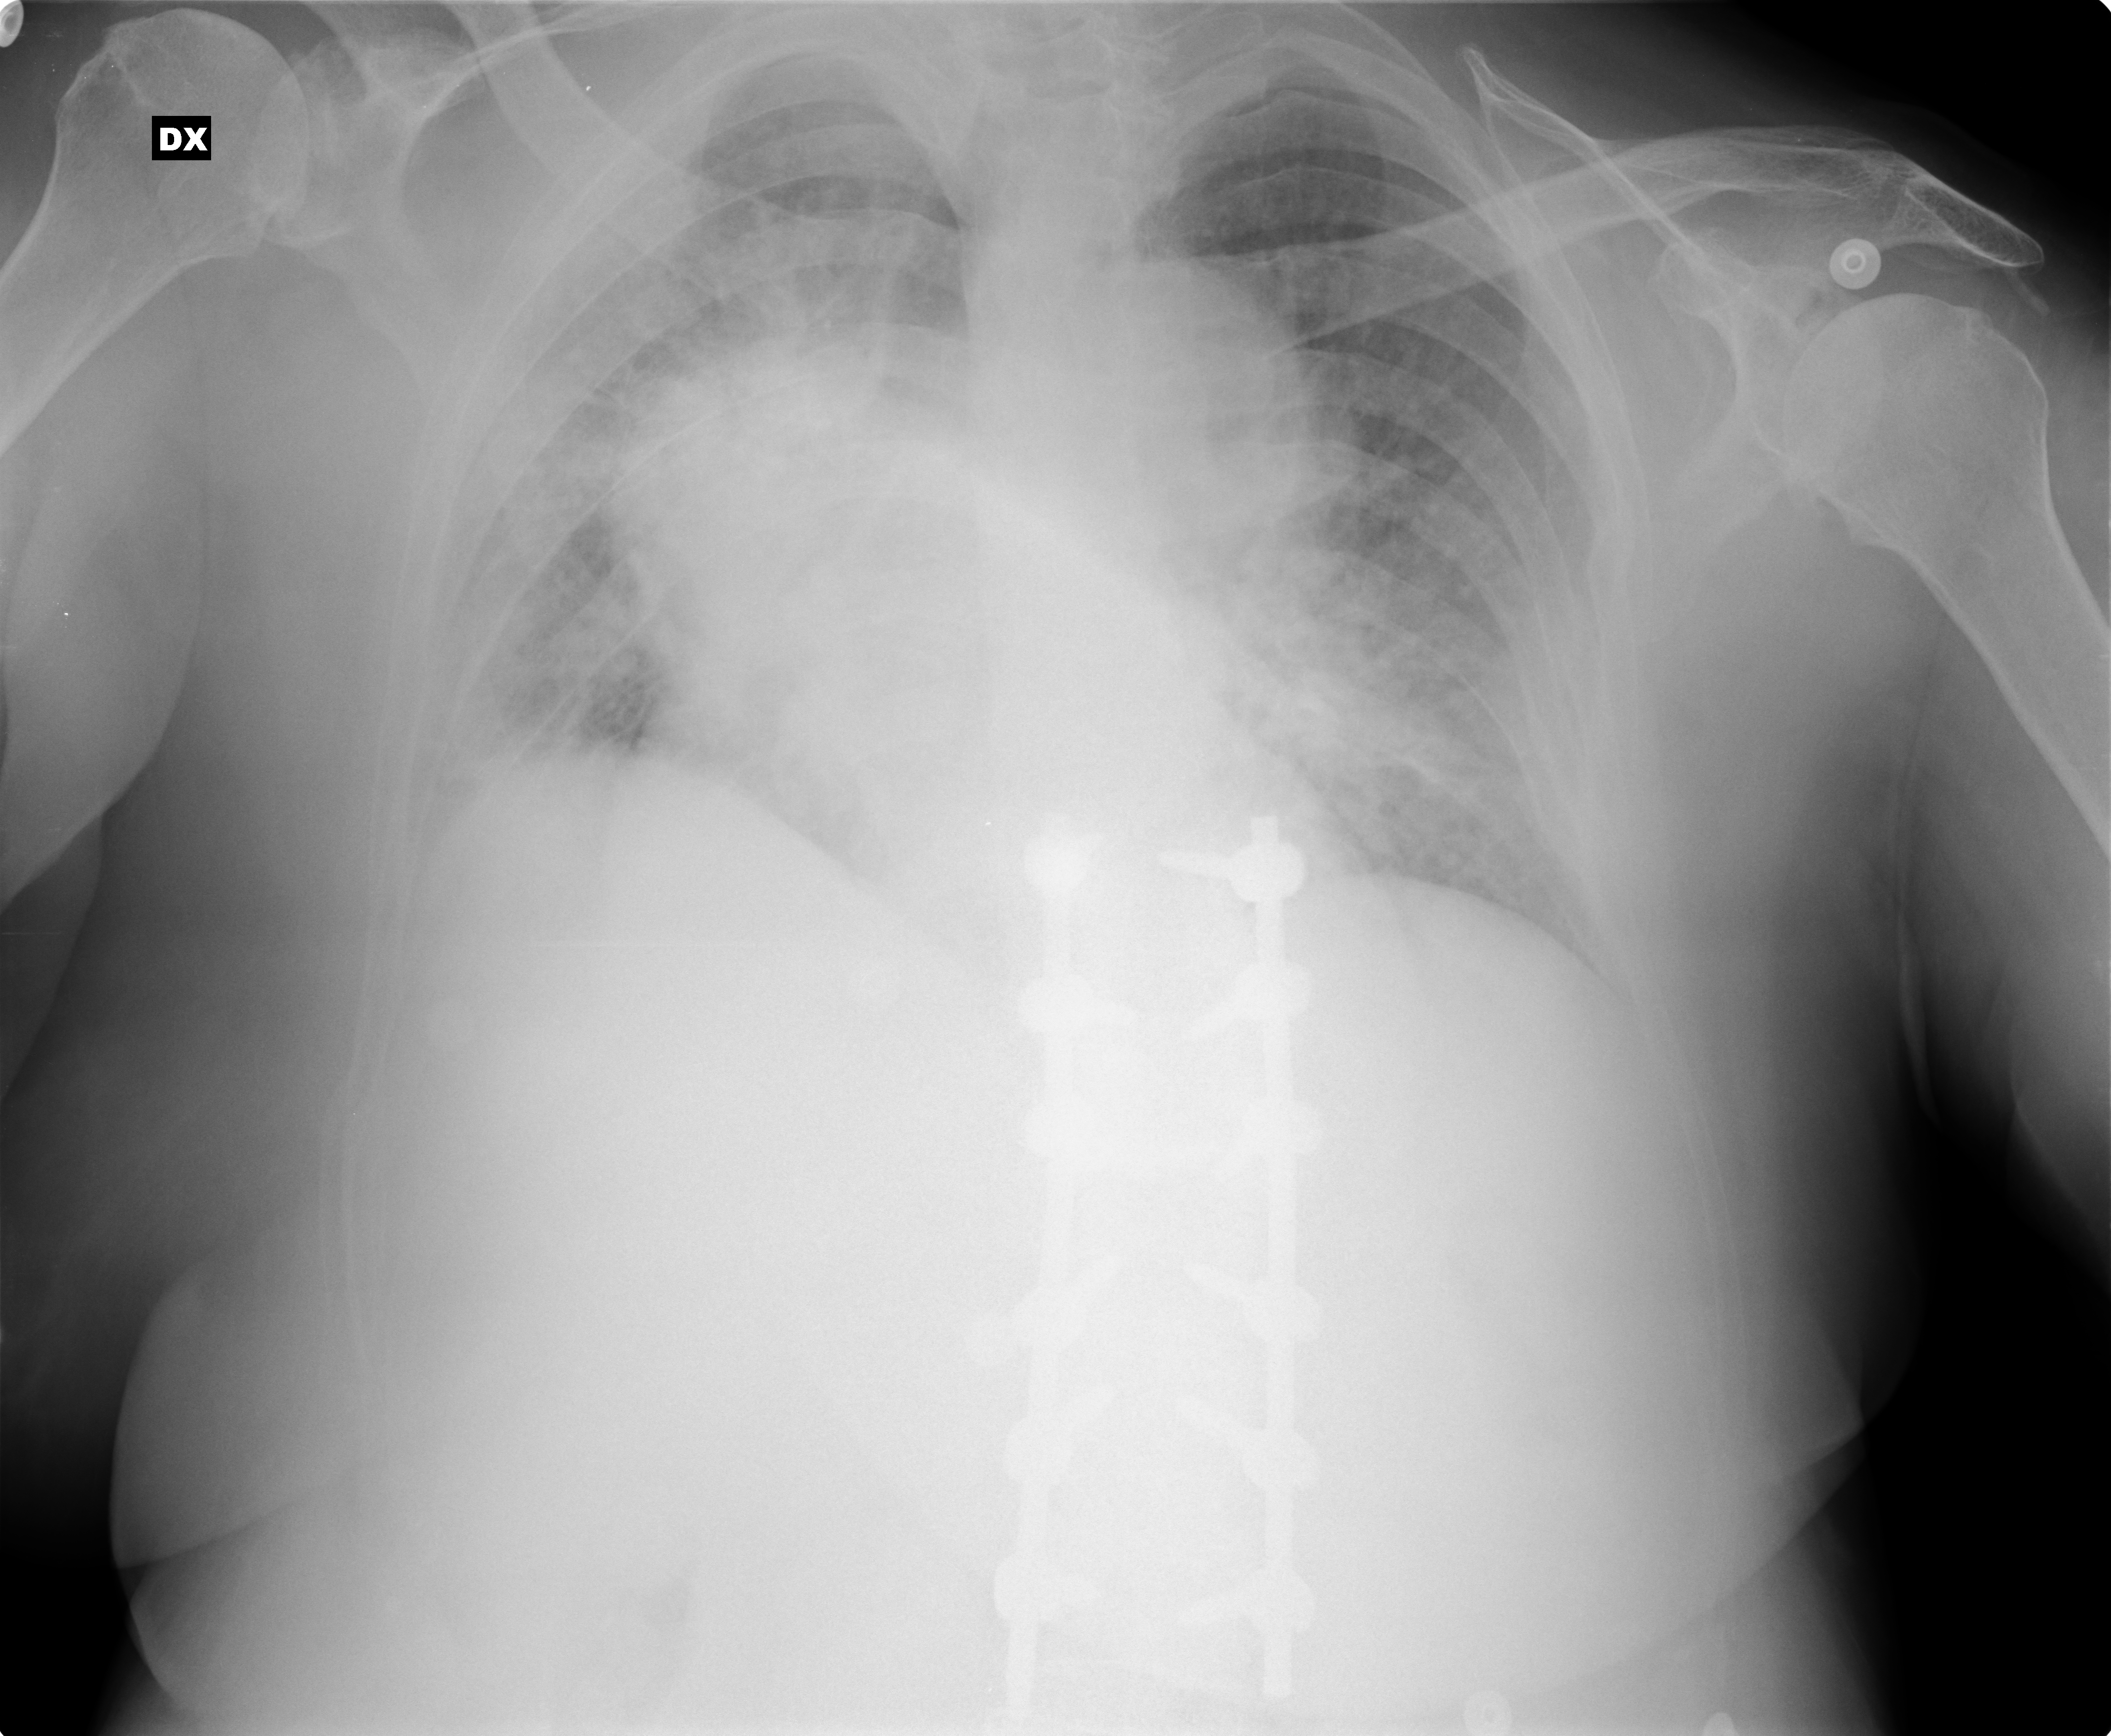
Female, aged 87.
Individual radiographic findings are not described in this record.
Radiograph of the thorax.
LABORATORY (SARS-CoV-2, nasopharyngeal swab):
Negative.